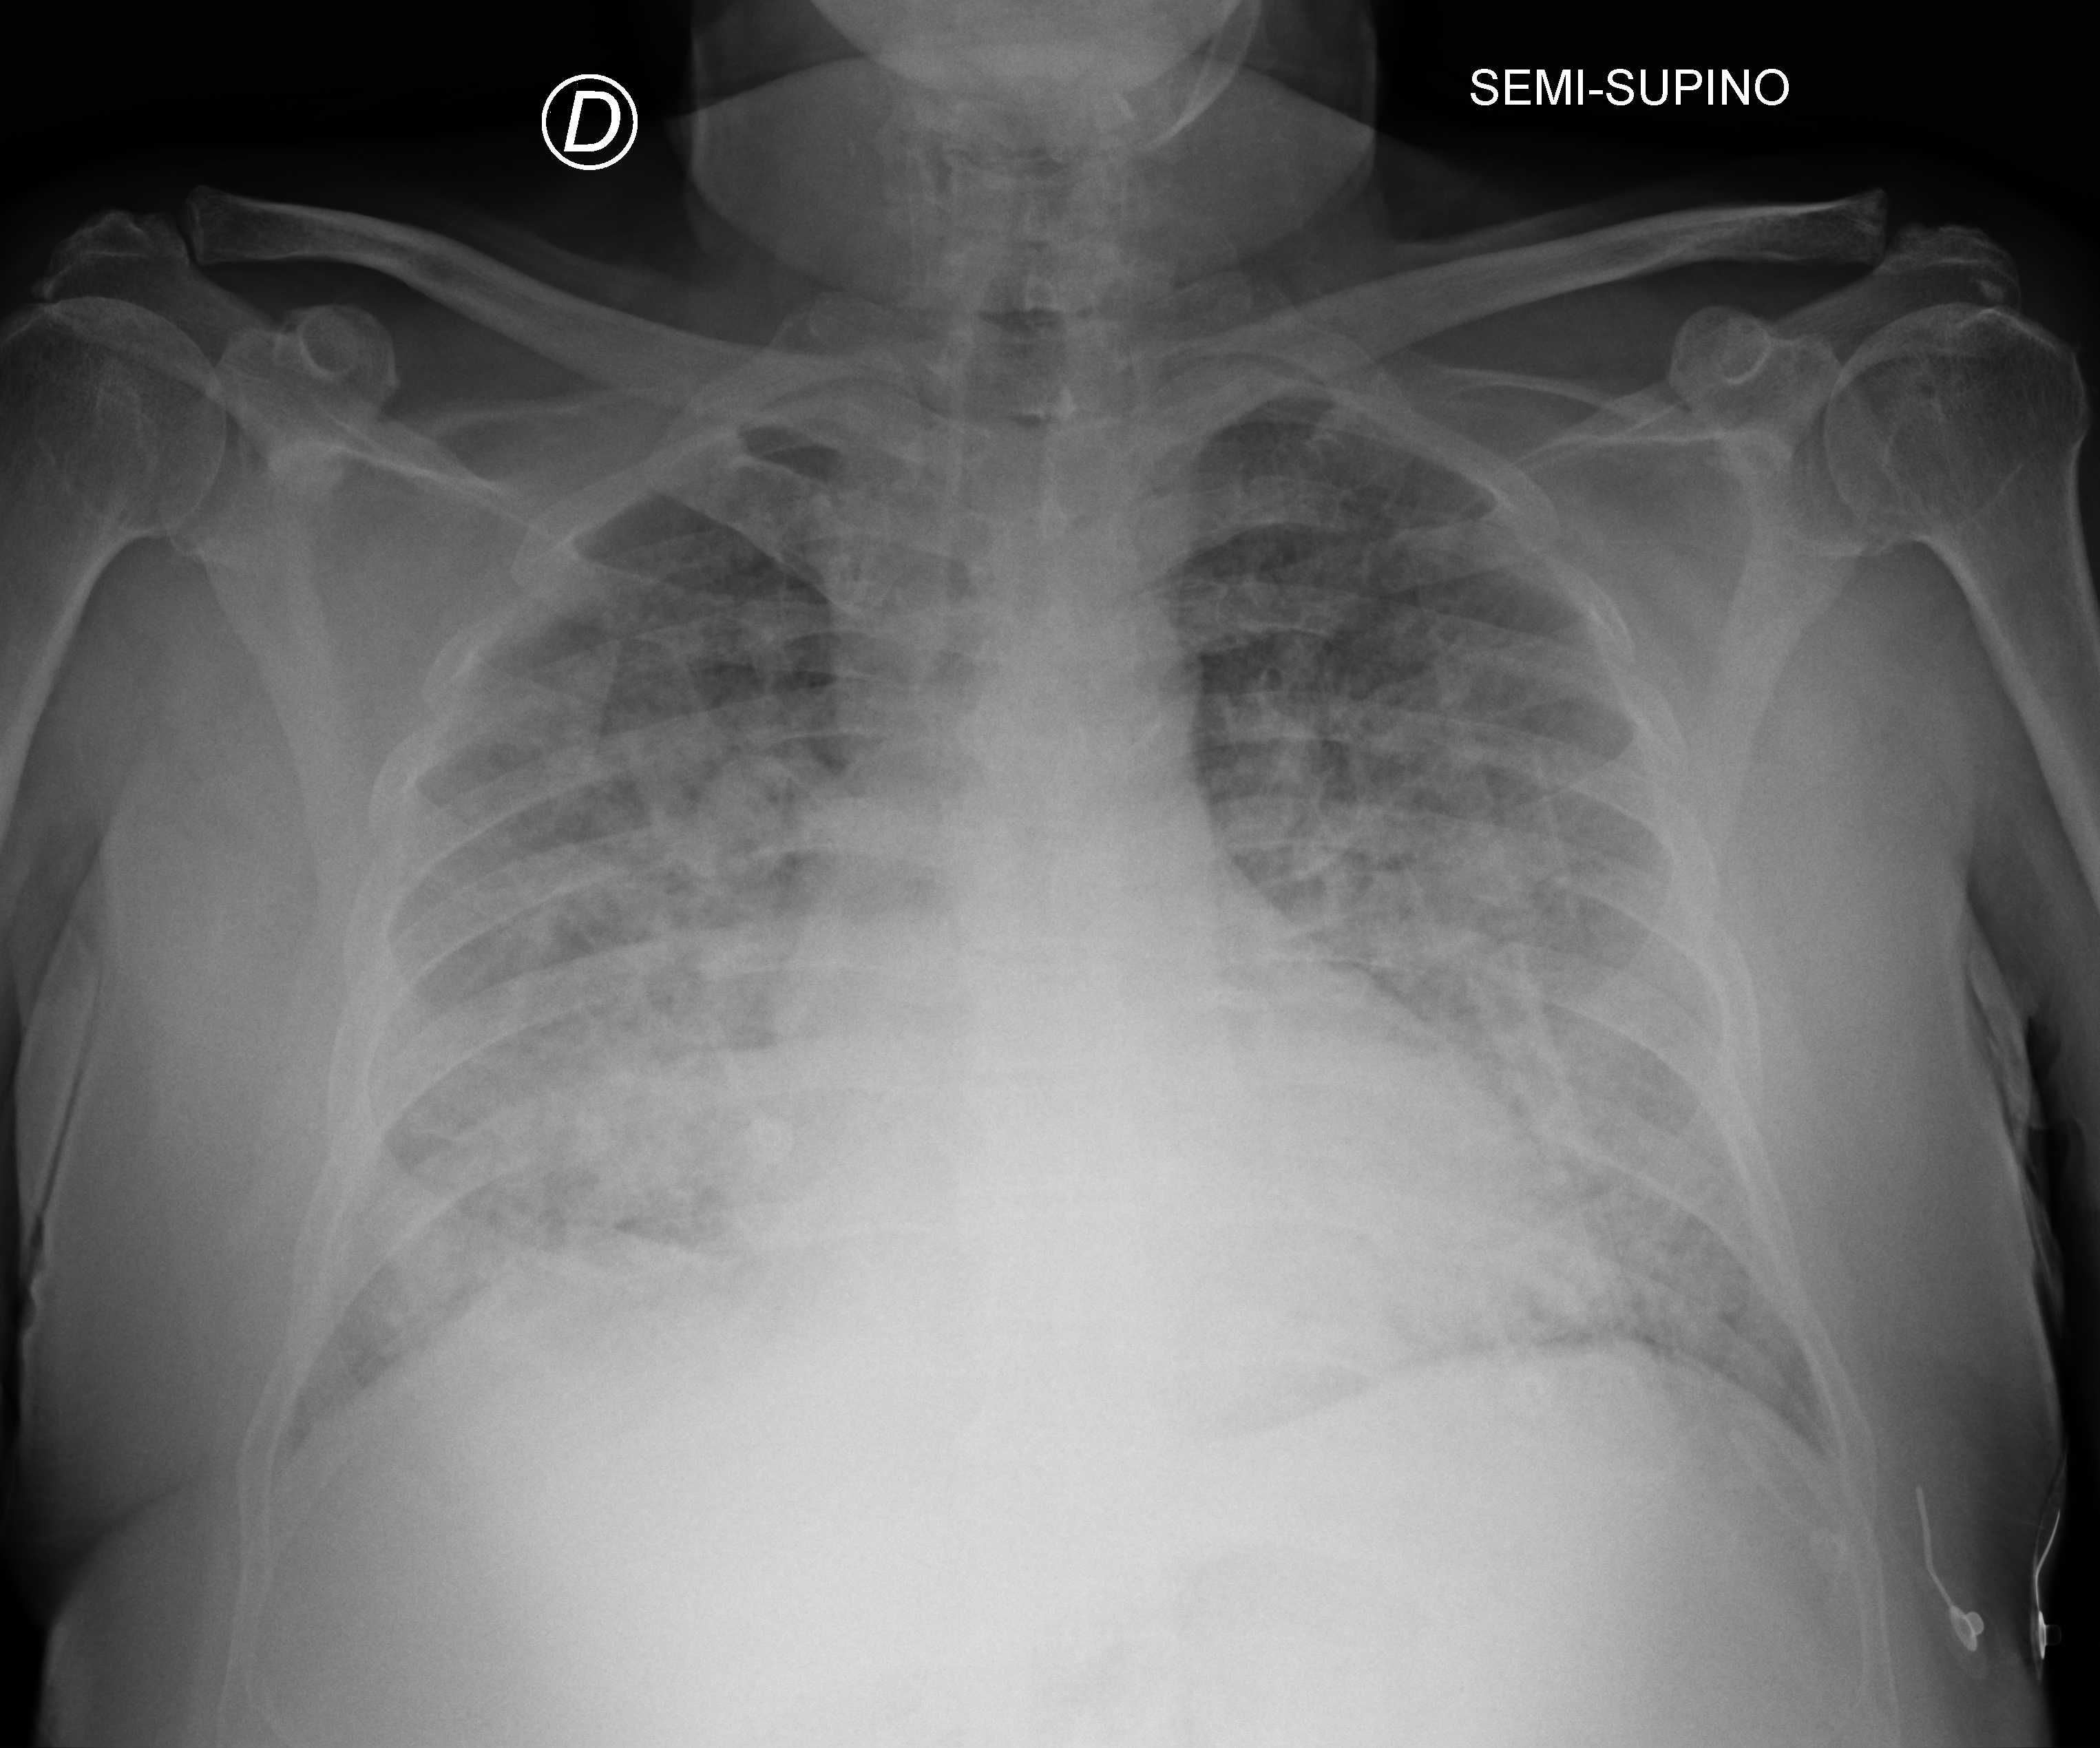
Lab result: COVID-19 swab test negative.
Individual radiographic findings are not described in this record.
Plain film of the chest, anteroposterior (AP) view.
A radiological abnormality was recorded.